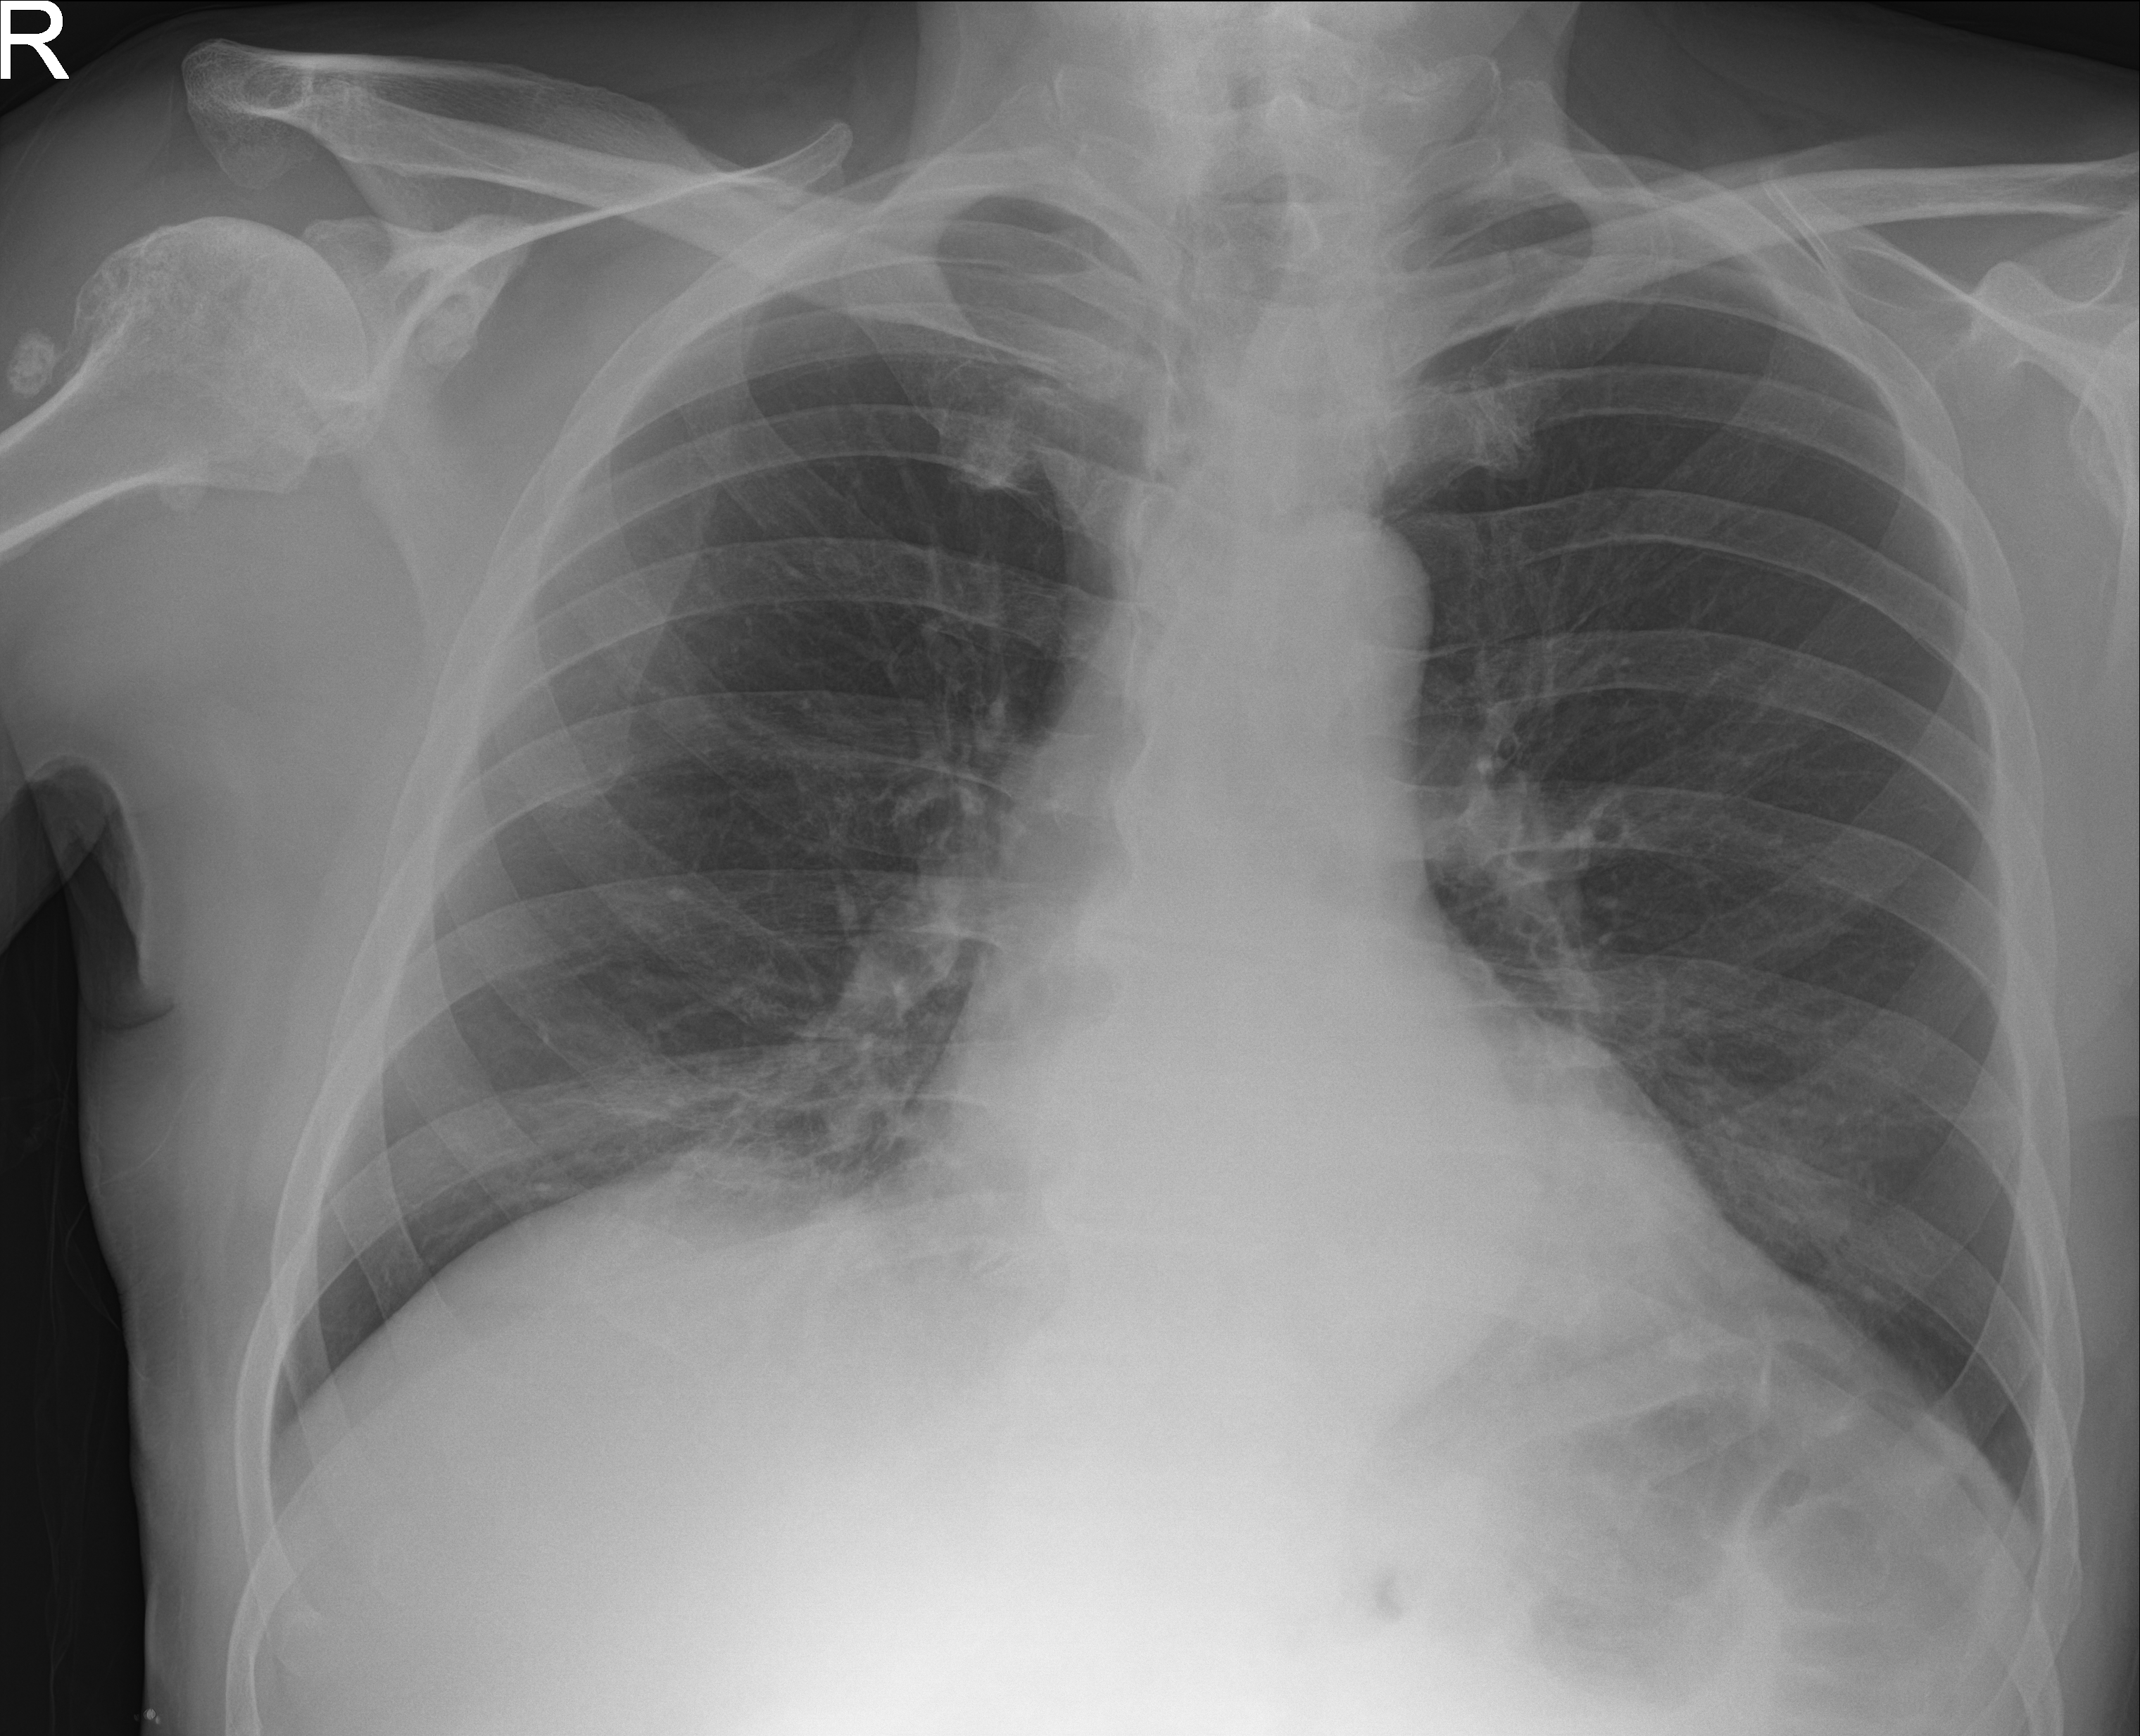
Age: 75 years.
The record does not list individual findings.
Study: chest X-ray
View: AP (anteroposterior)
Patient sex: male
SARS-CoV-2 swab result: positive